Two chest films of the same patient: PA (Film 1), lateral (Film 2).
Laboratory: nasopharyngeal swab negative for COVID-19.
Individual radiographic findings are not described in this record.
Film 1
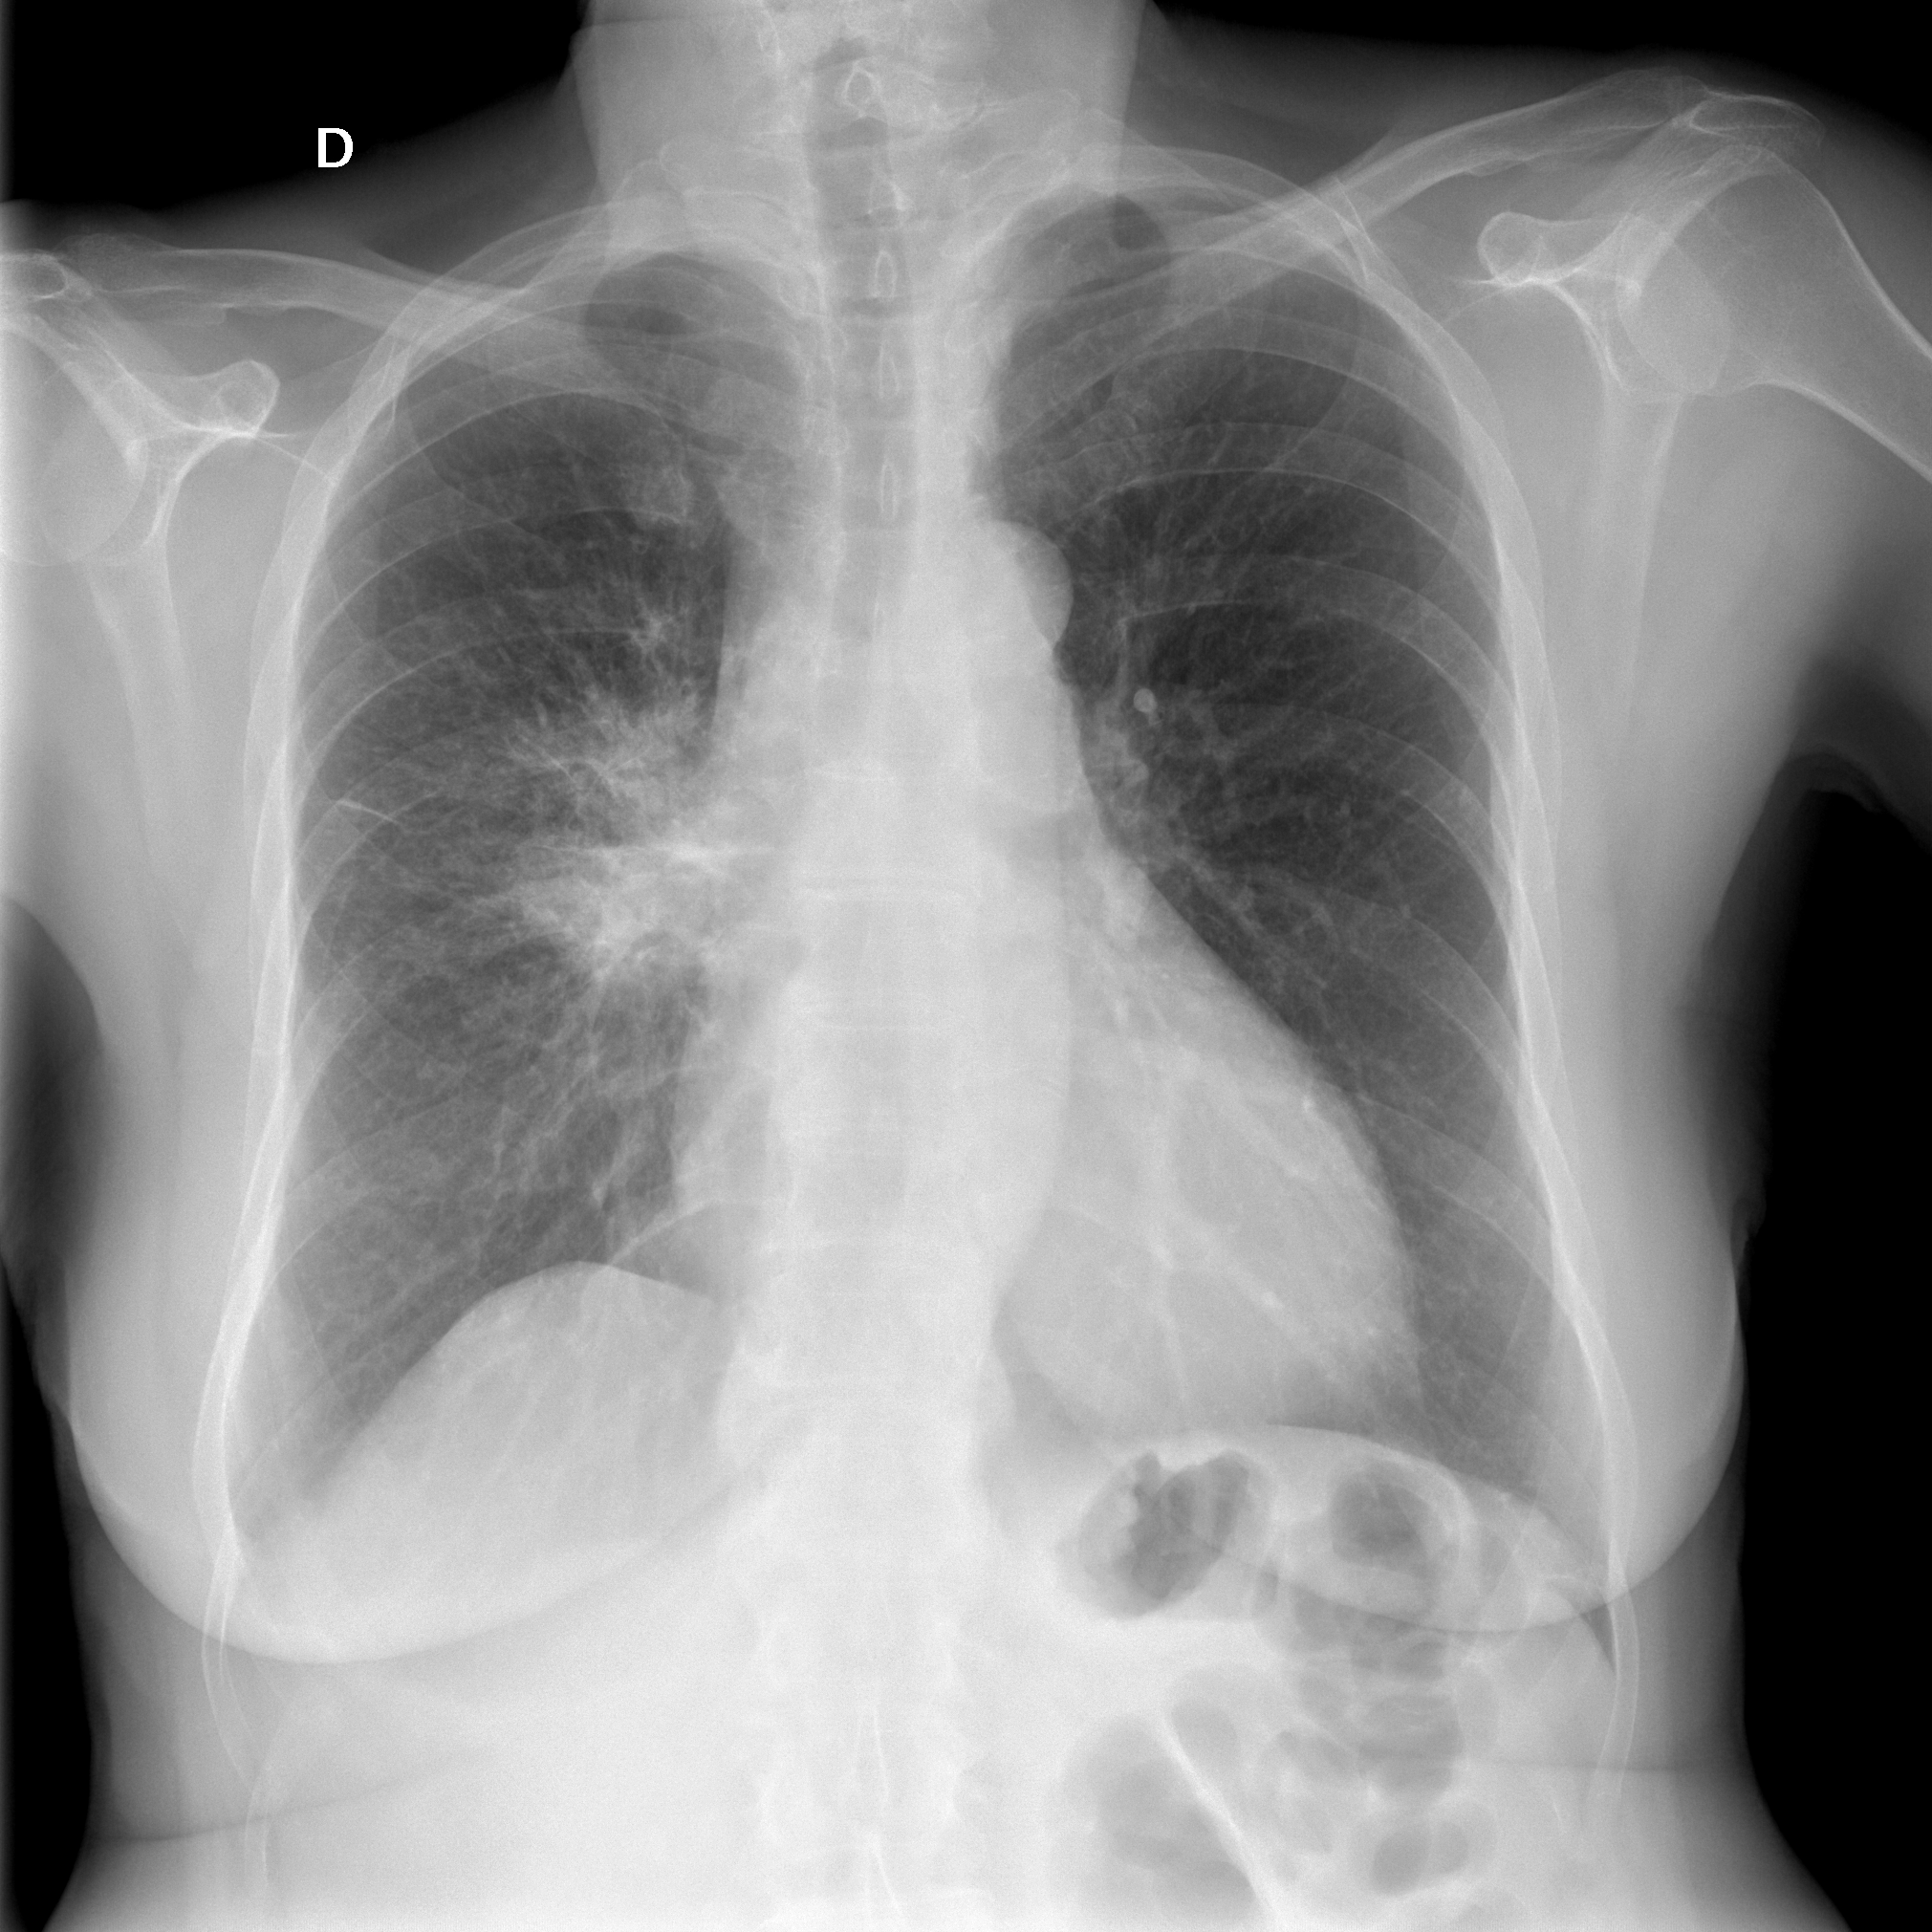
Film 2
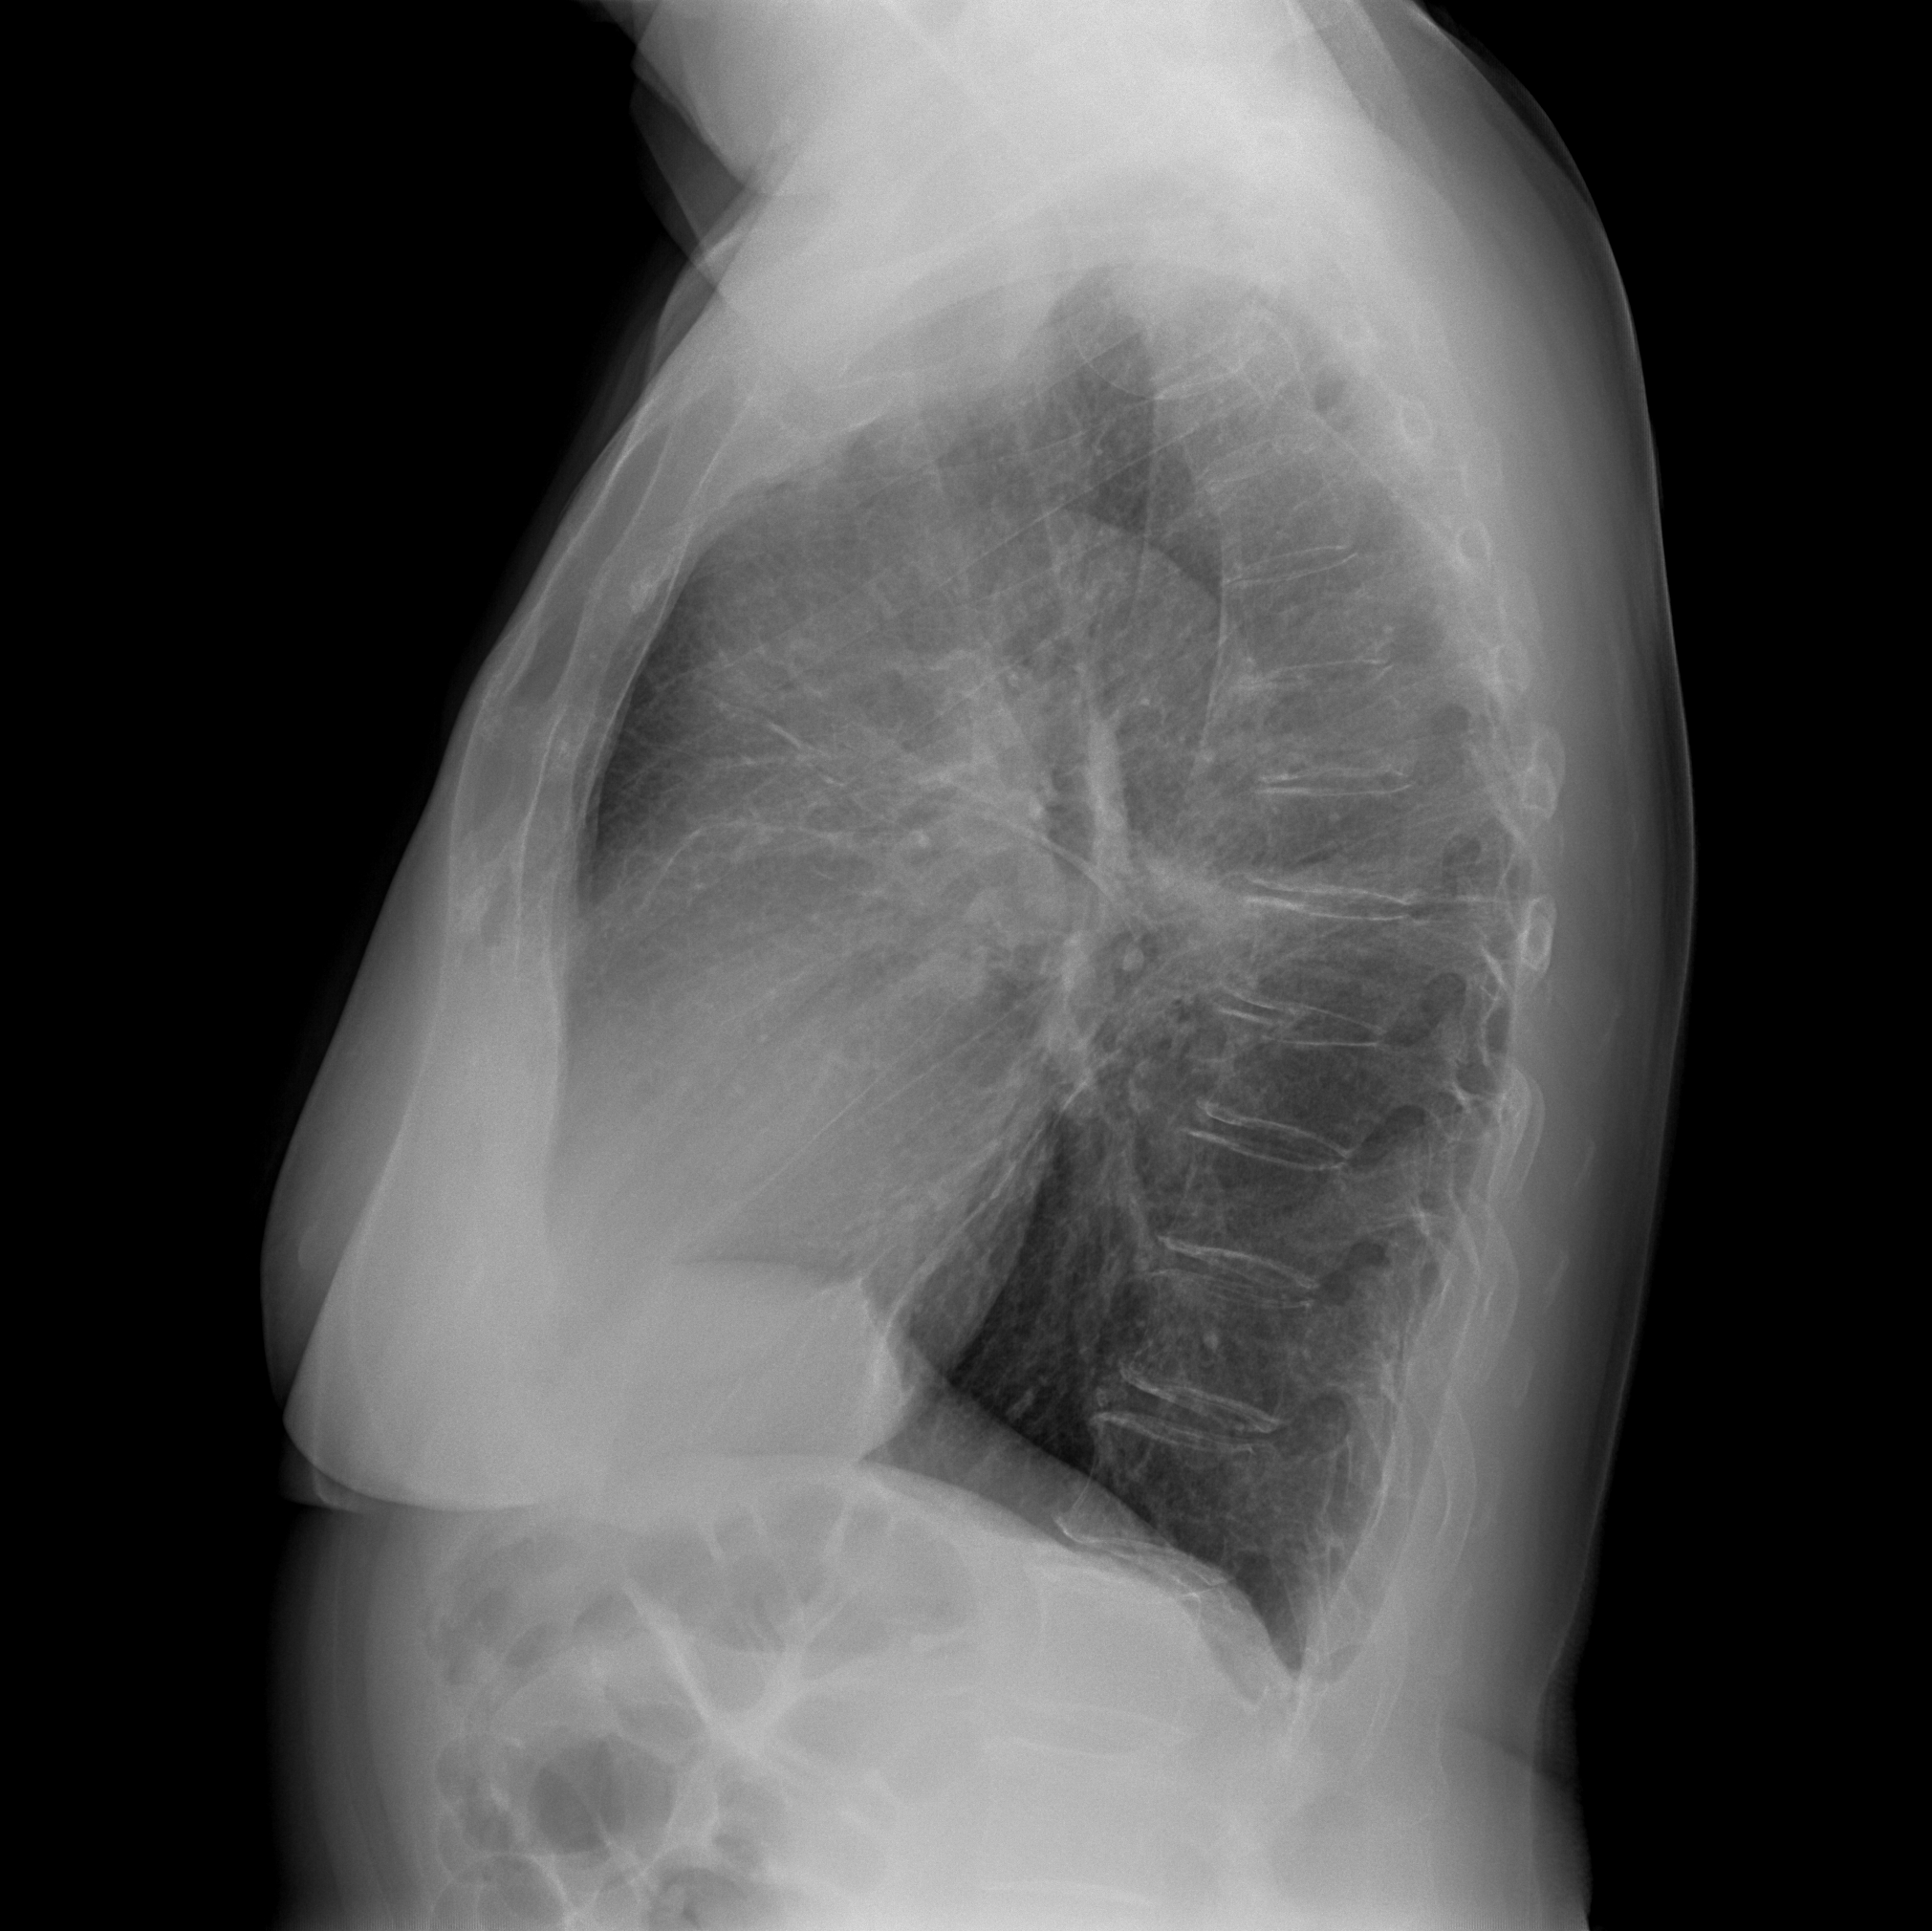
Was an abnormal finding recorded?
Yes. The examination was classed as showing a radiological finding.